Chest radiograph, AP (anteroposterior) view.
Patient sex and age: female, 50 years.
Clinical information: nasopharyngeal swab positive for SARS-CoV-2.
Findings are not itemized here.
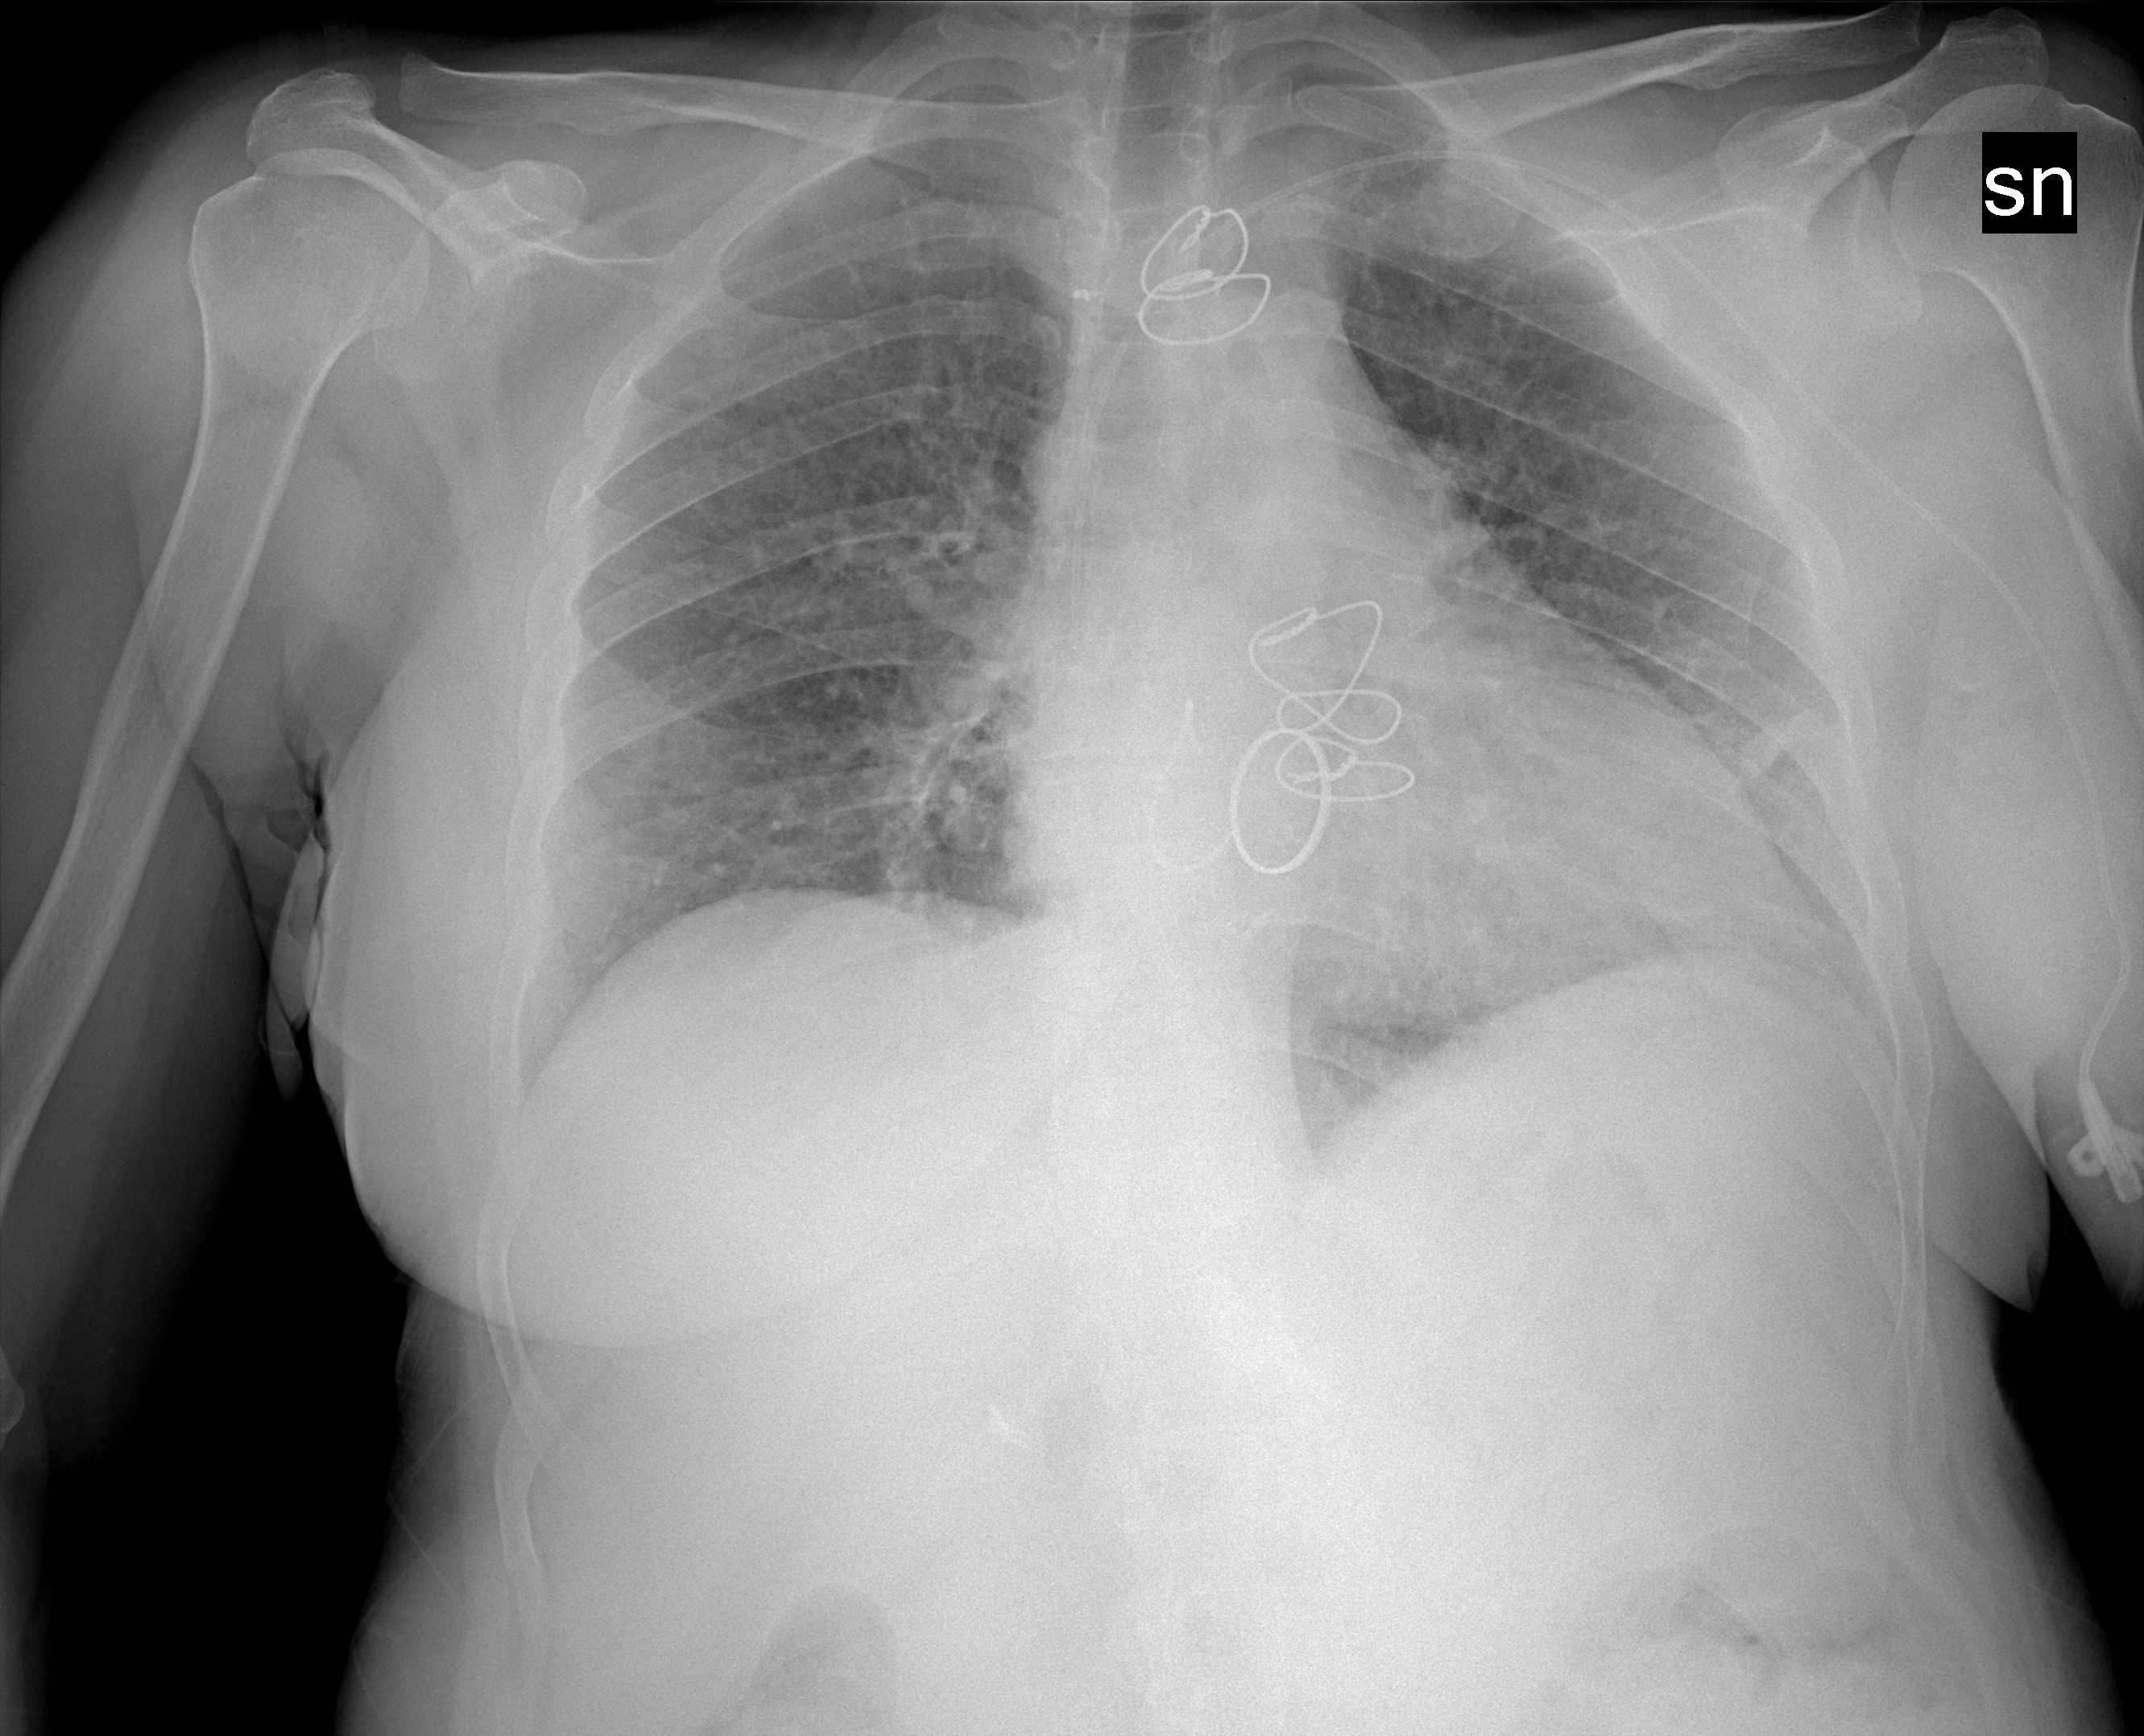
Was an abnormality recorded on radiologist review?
No. Radiologists classed the examination as showing no apparent lung pathology.